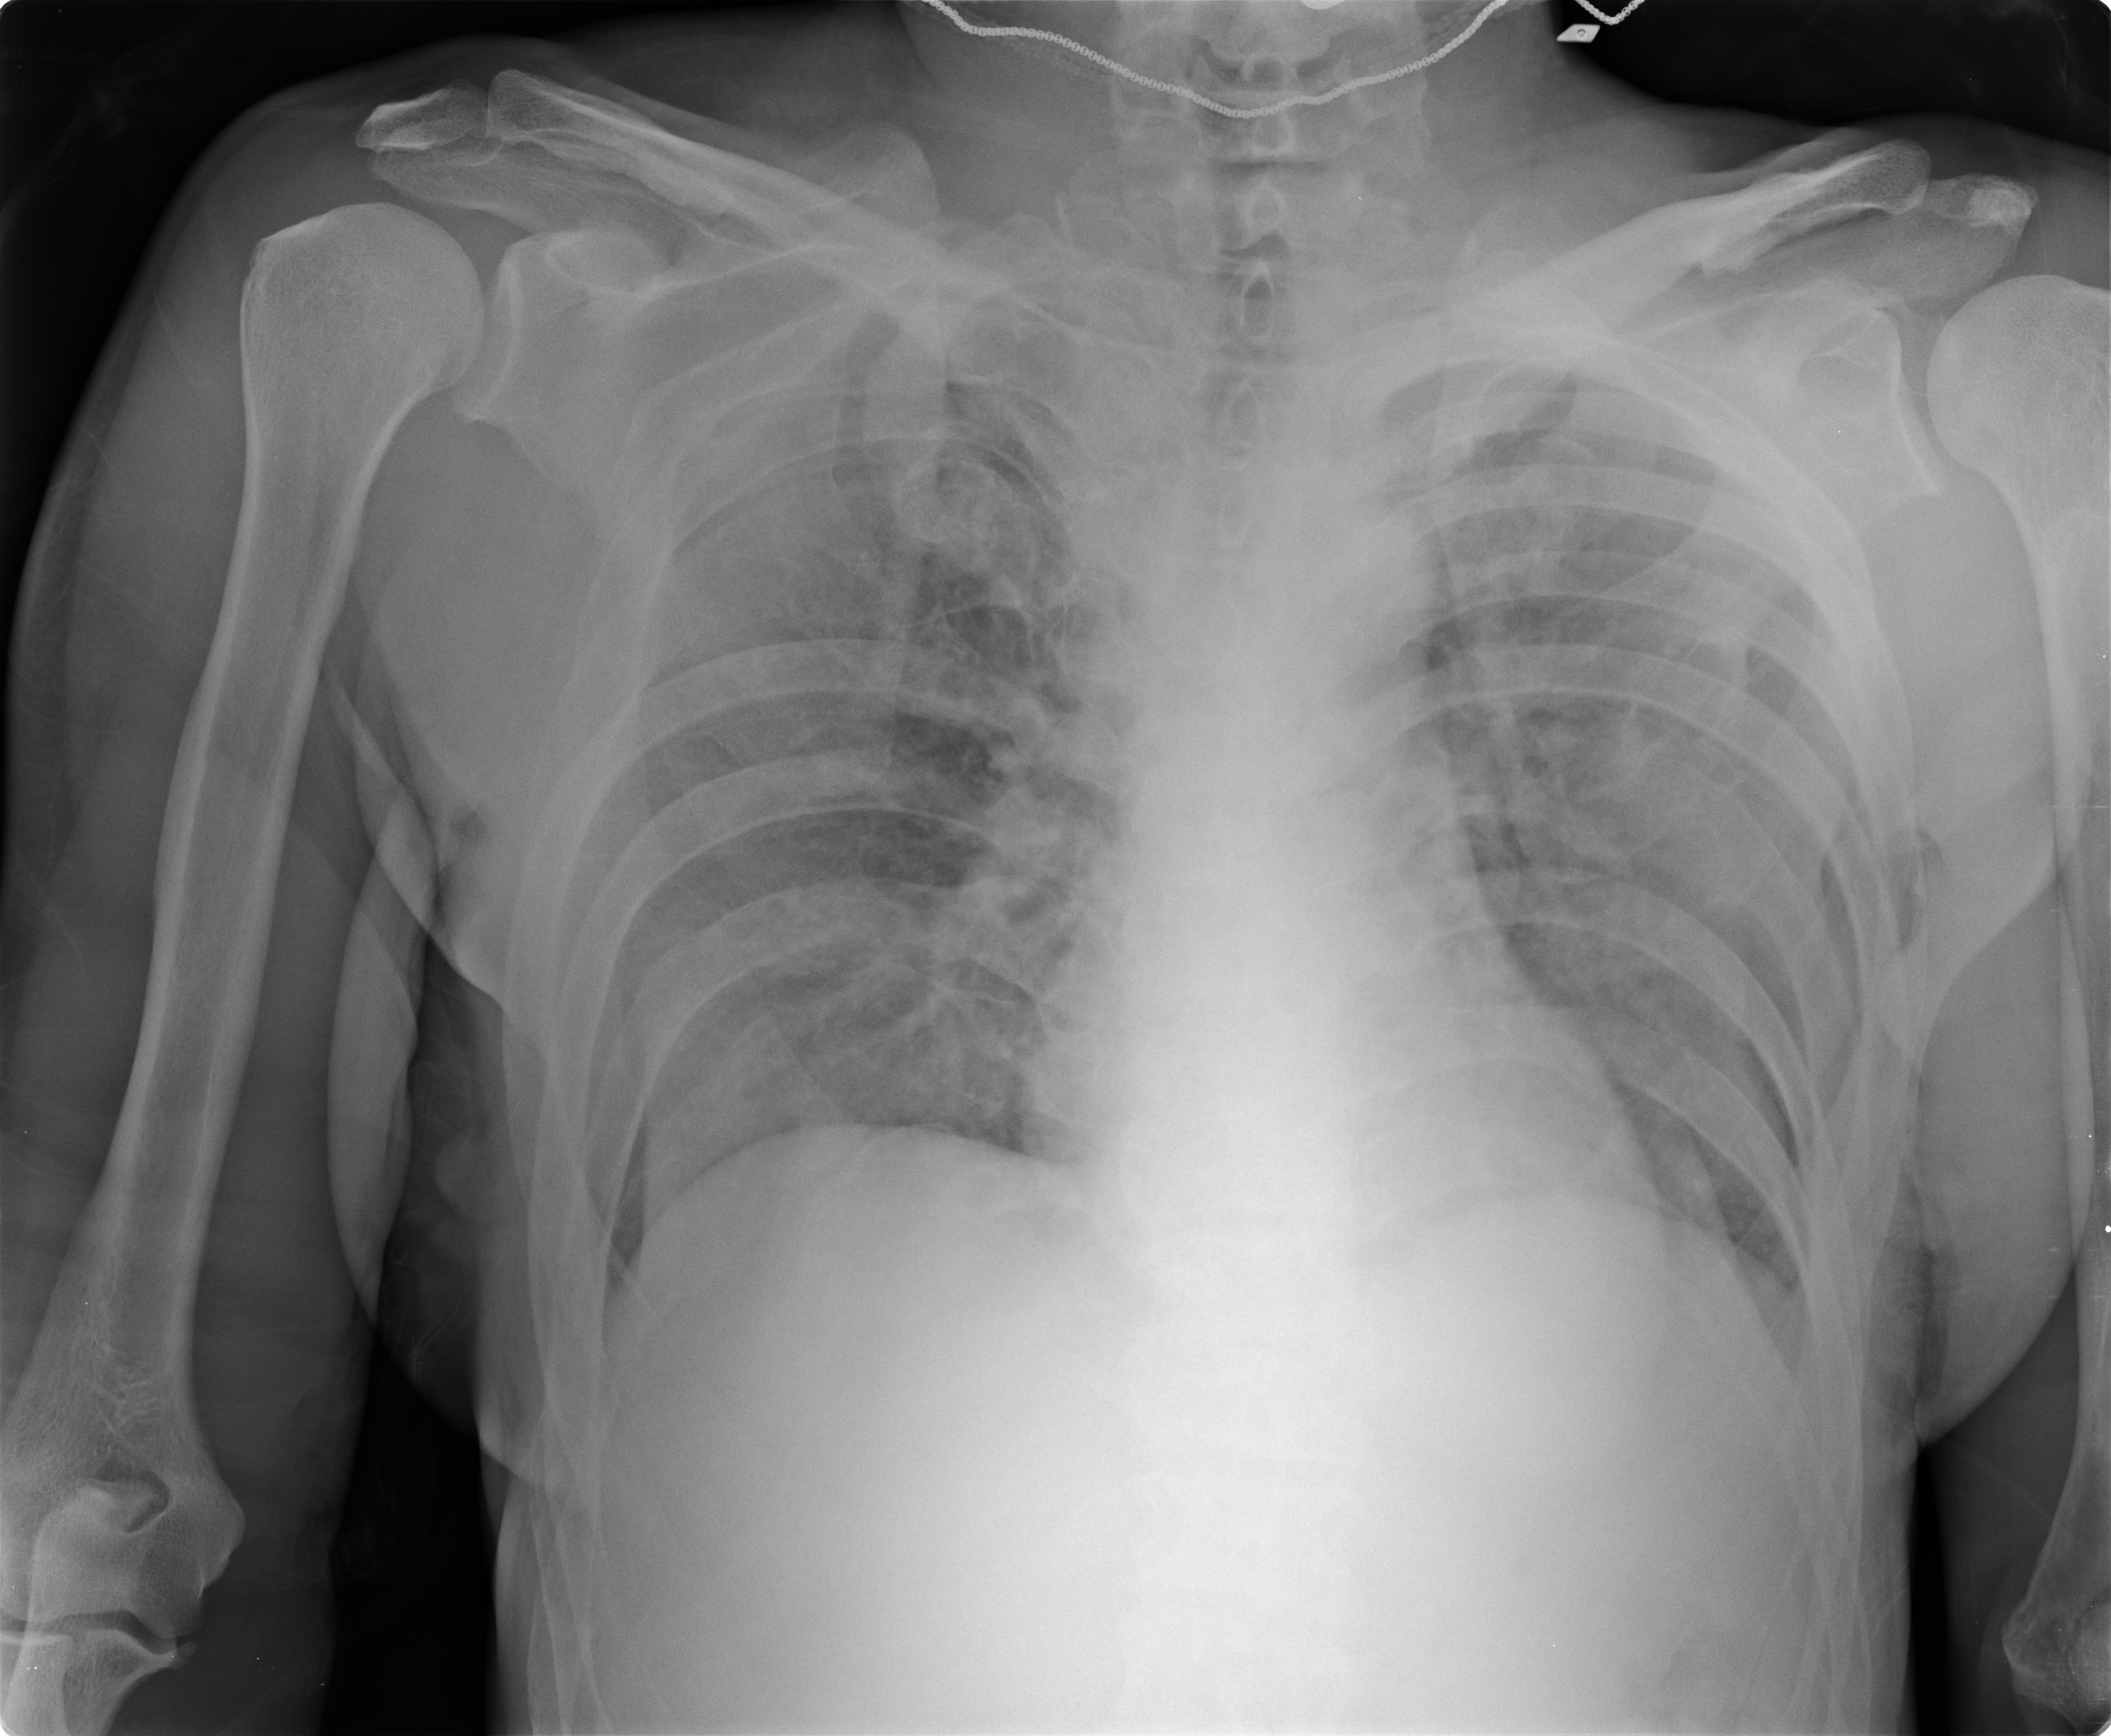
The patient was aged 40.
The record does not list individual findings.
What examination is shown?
Chest X-ray.
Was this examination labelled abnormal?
Yes. The examination was labelled abnormal by radiologists.
A nasopharyngeal swab did not detect SARS-CoV-2 in this patient.